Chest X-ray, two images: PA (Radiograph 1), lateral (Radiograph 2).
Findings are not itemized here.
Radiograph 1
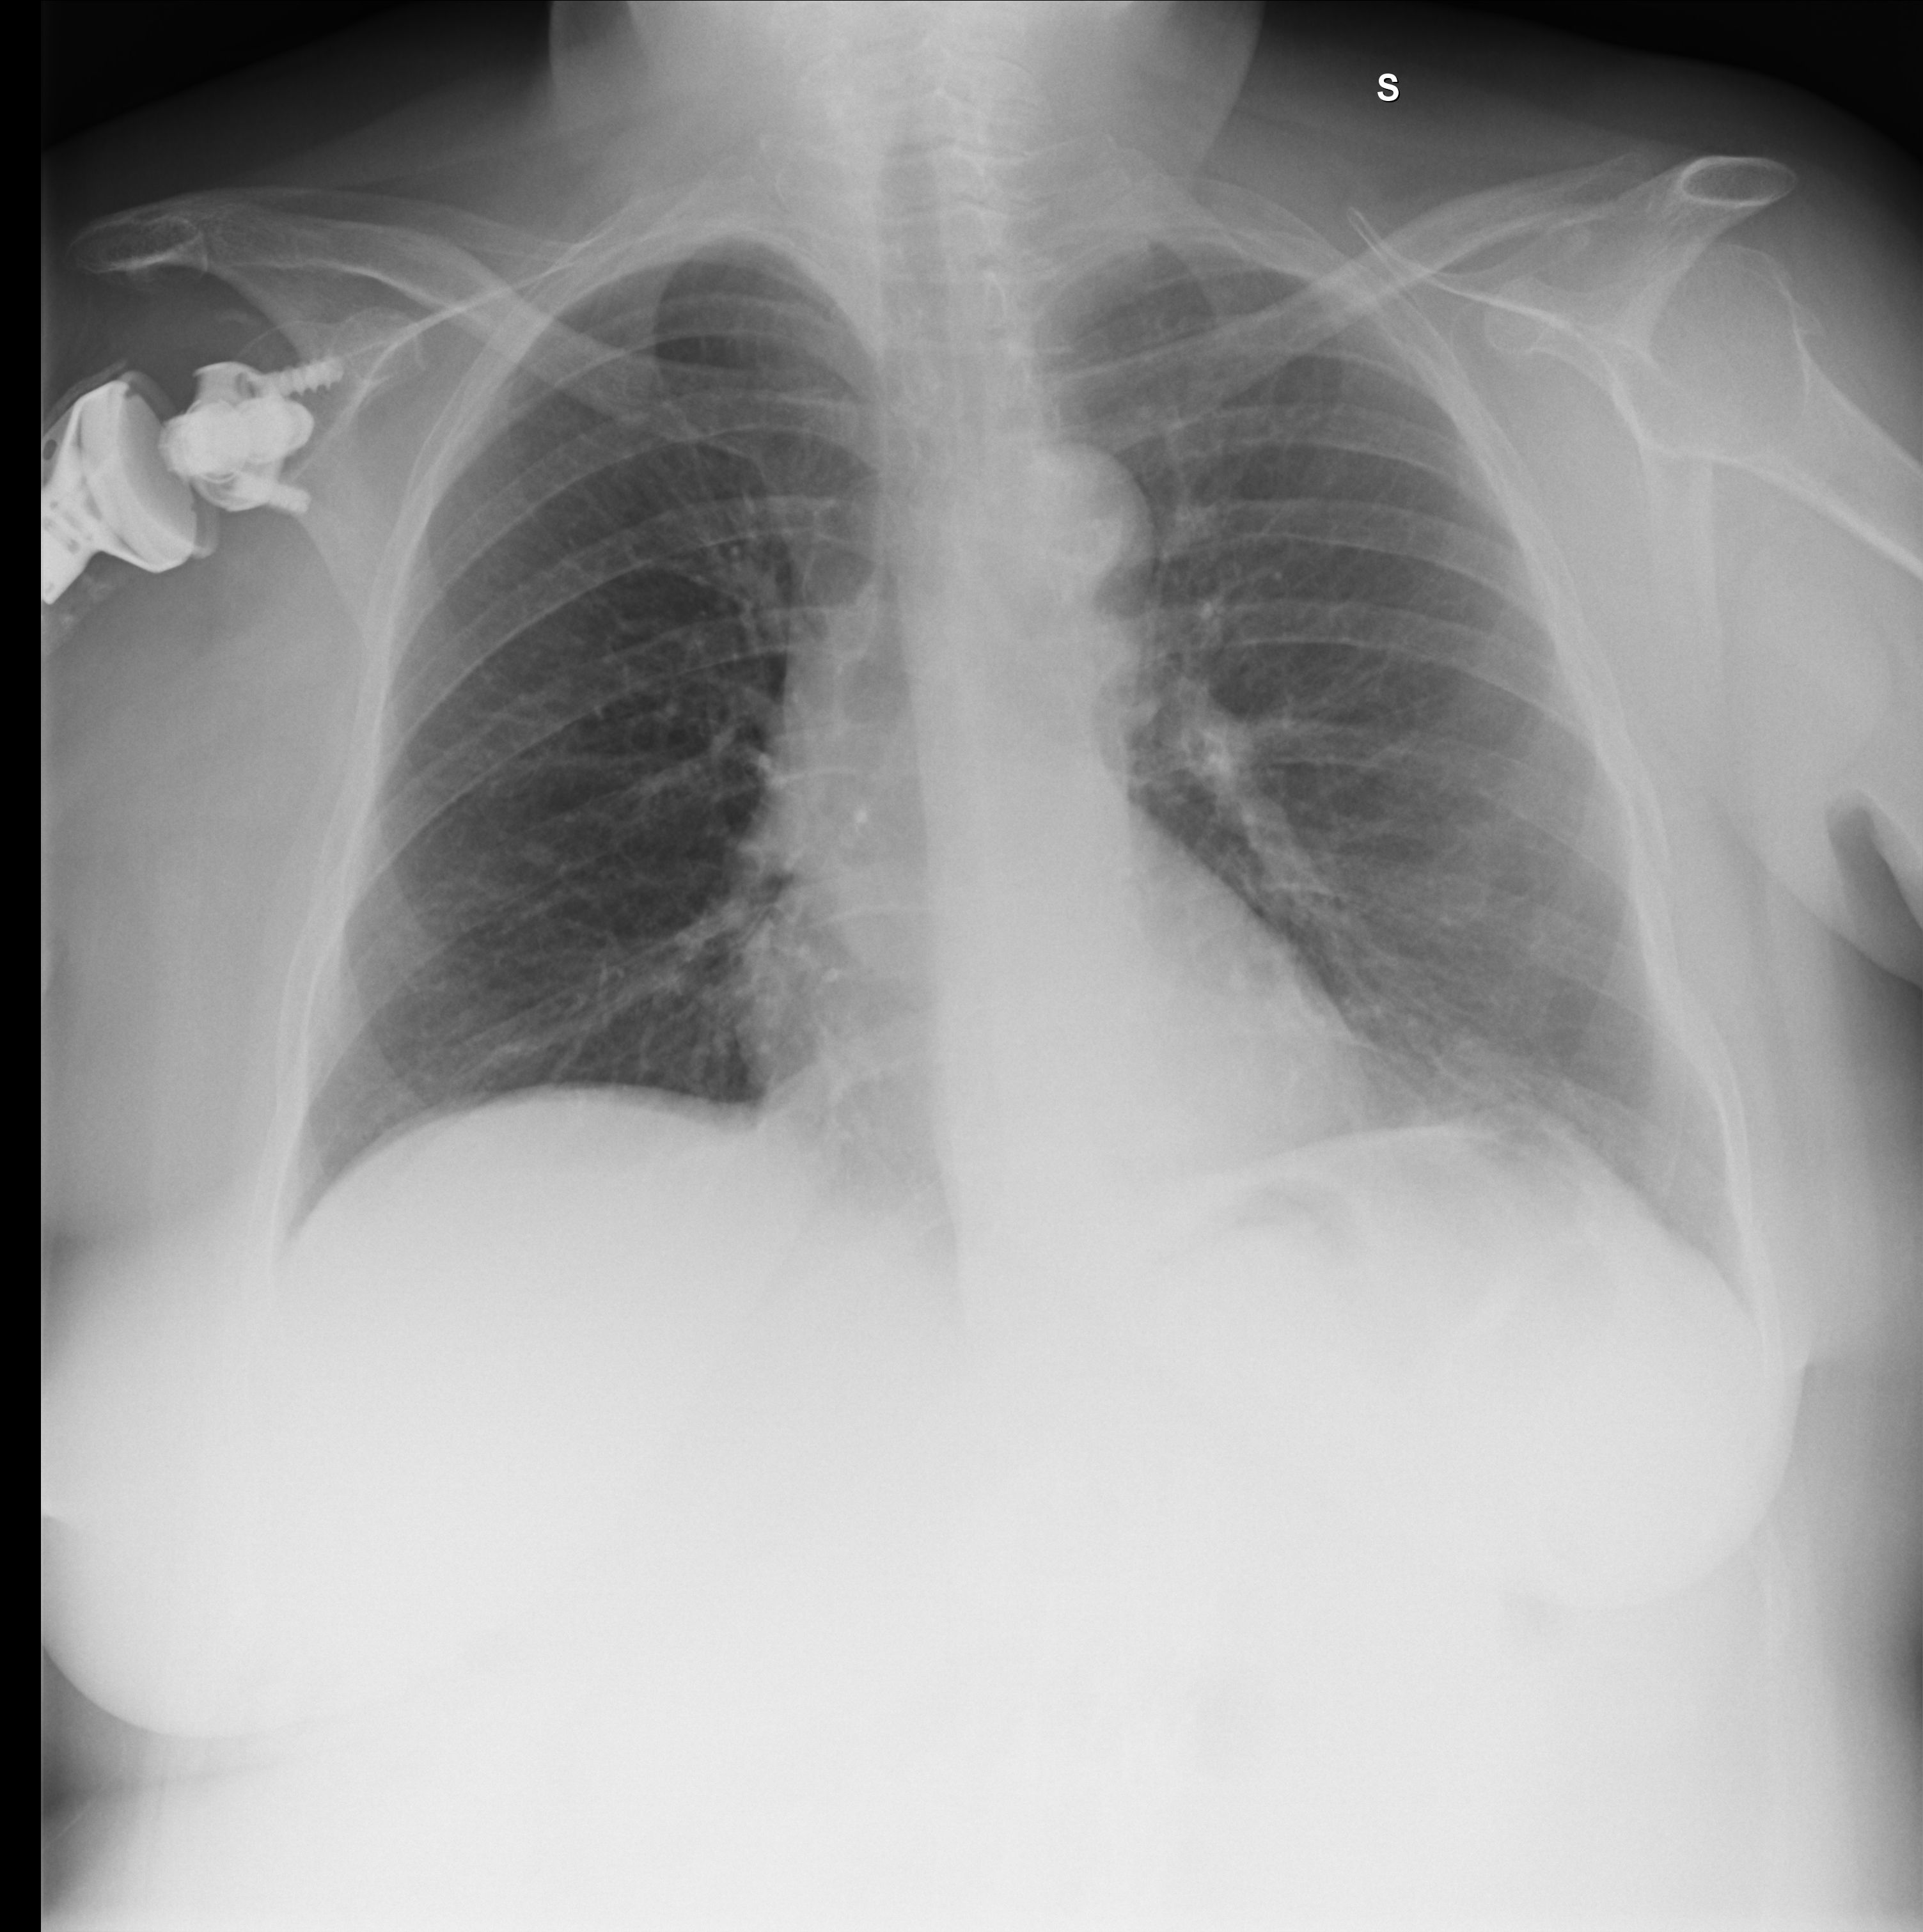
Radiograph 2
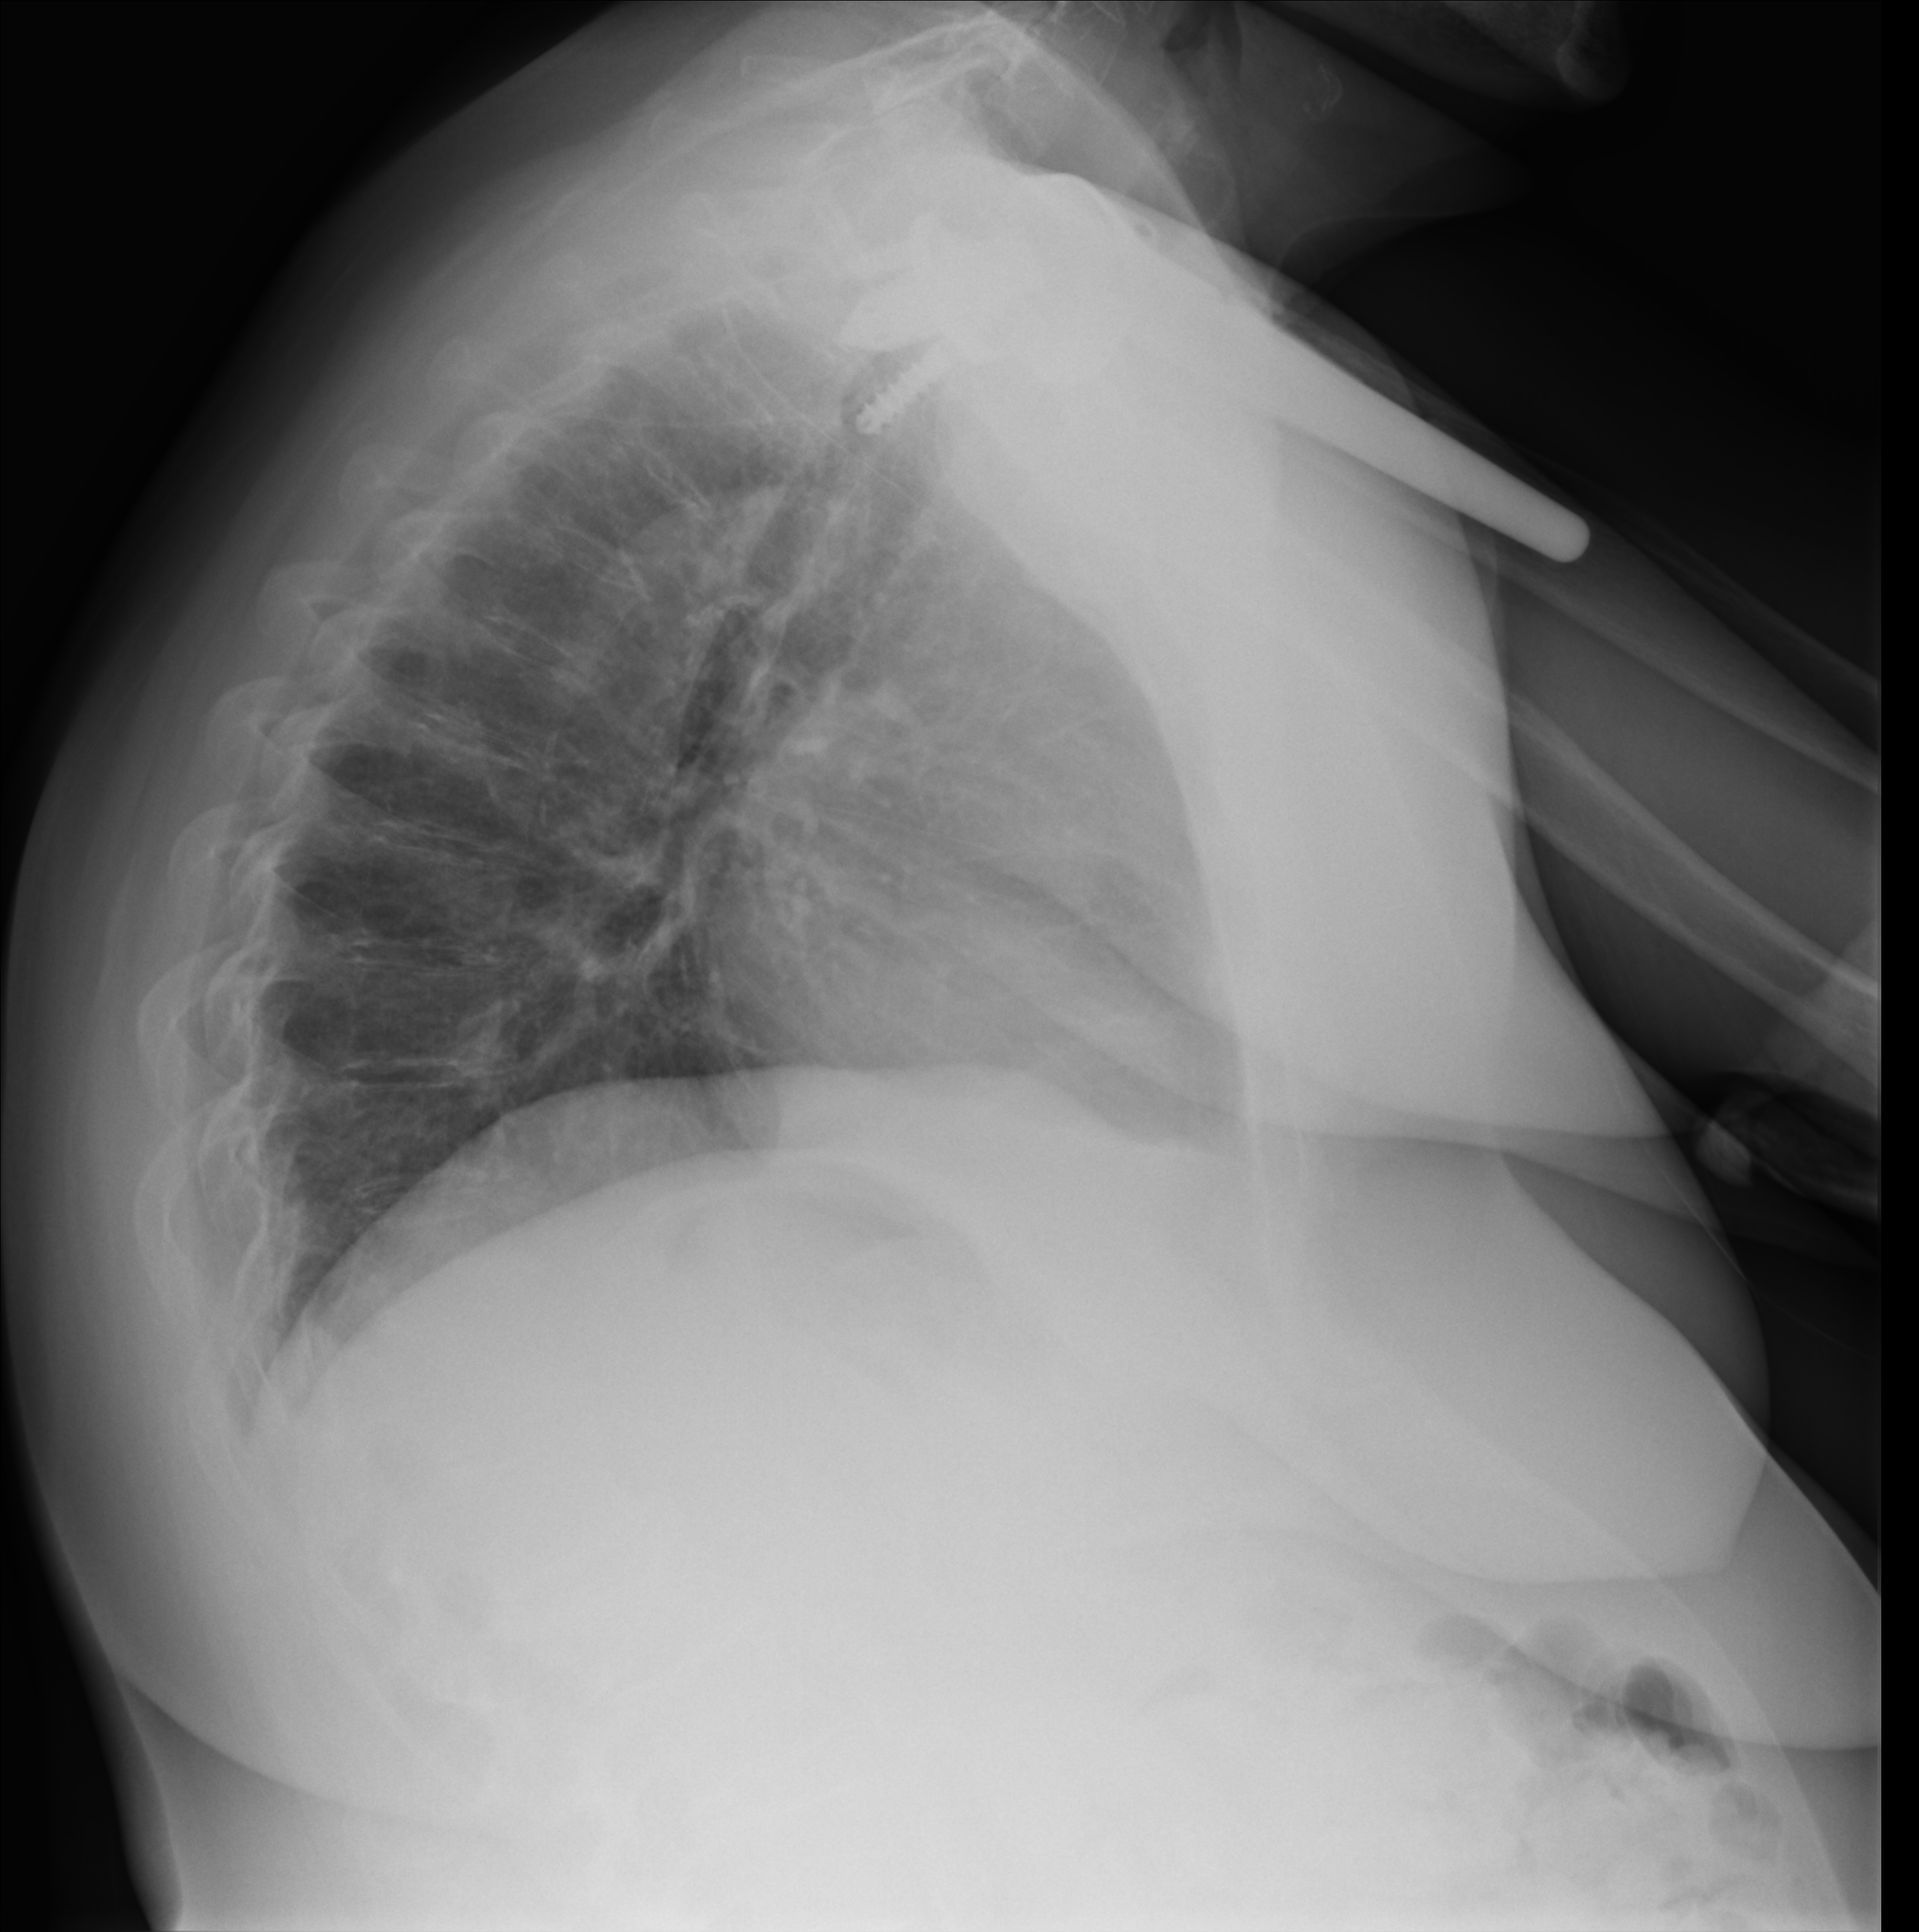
The patient's COVID-19 swab test came back negative.
No apparent lung pathology was recorded.